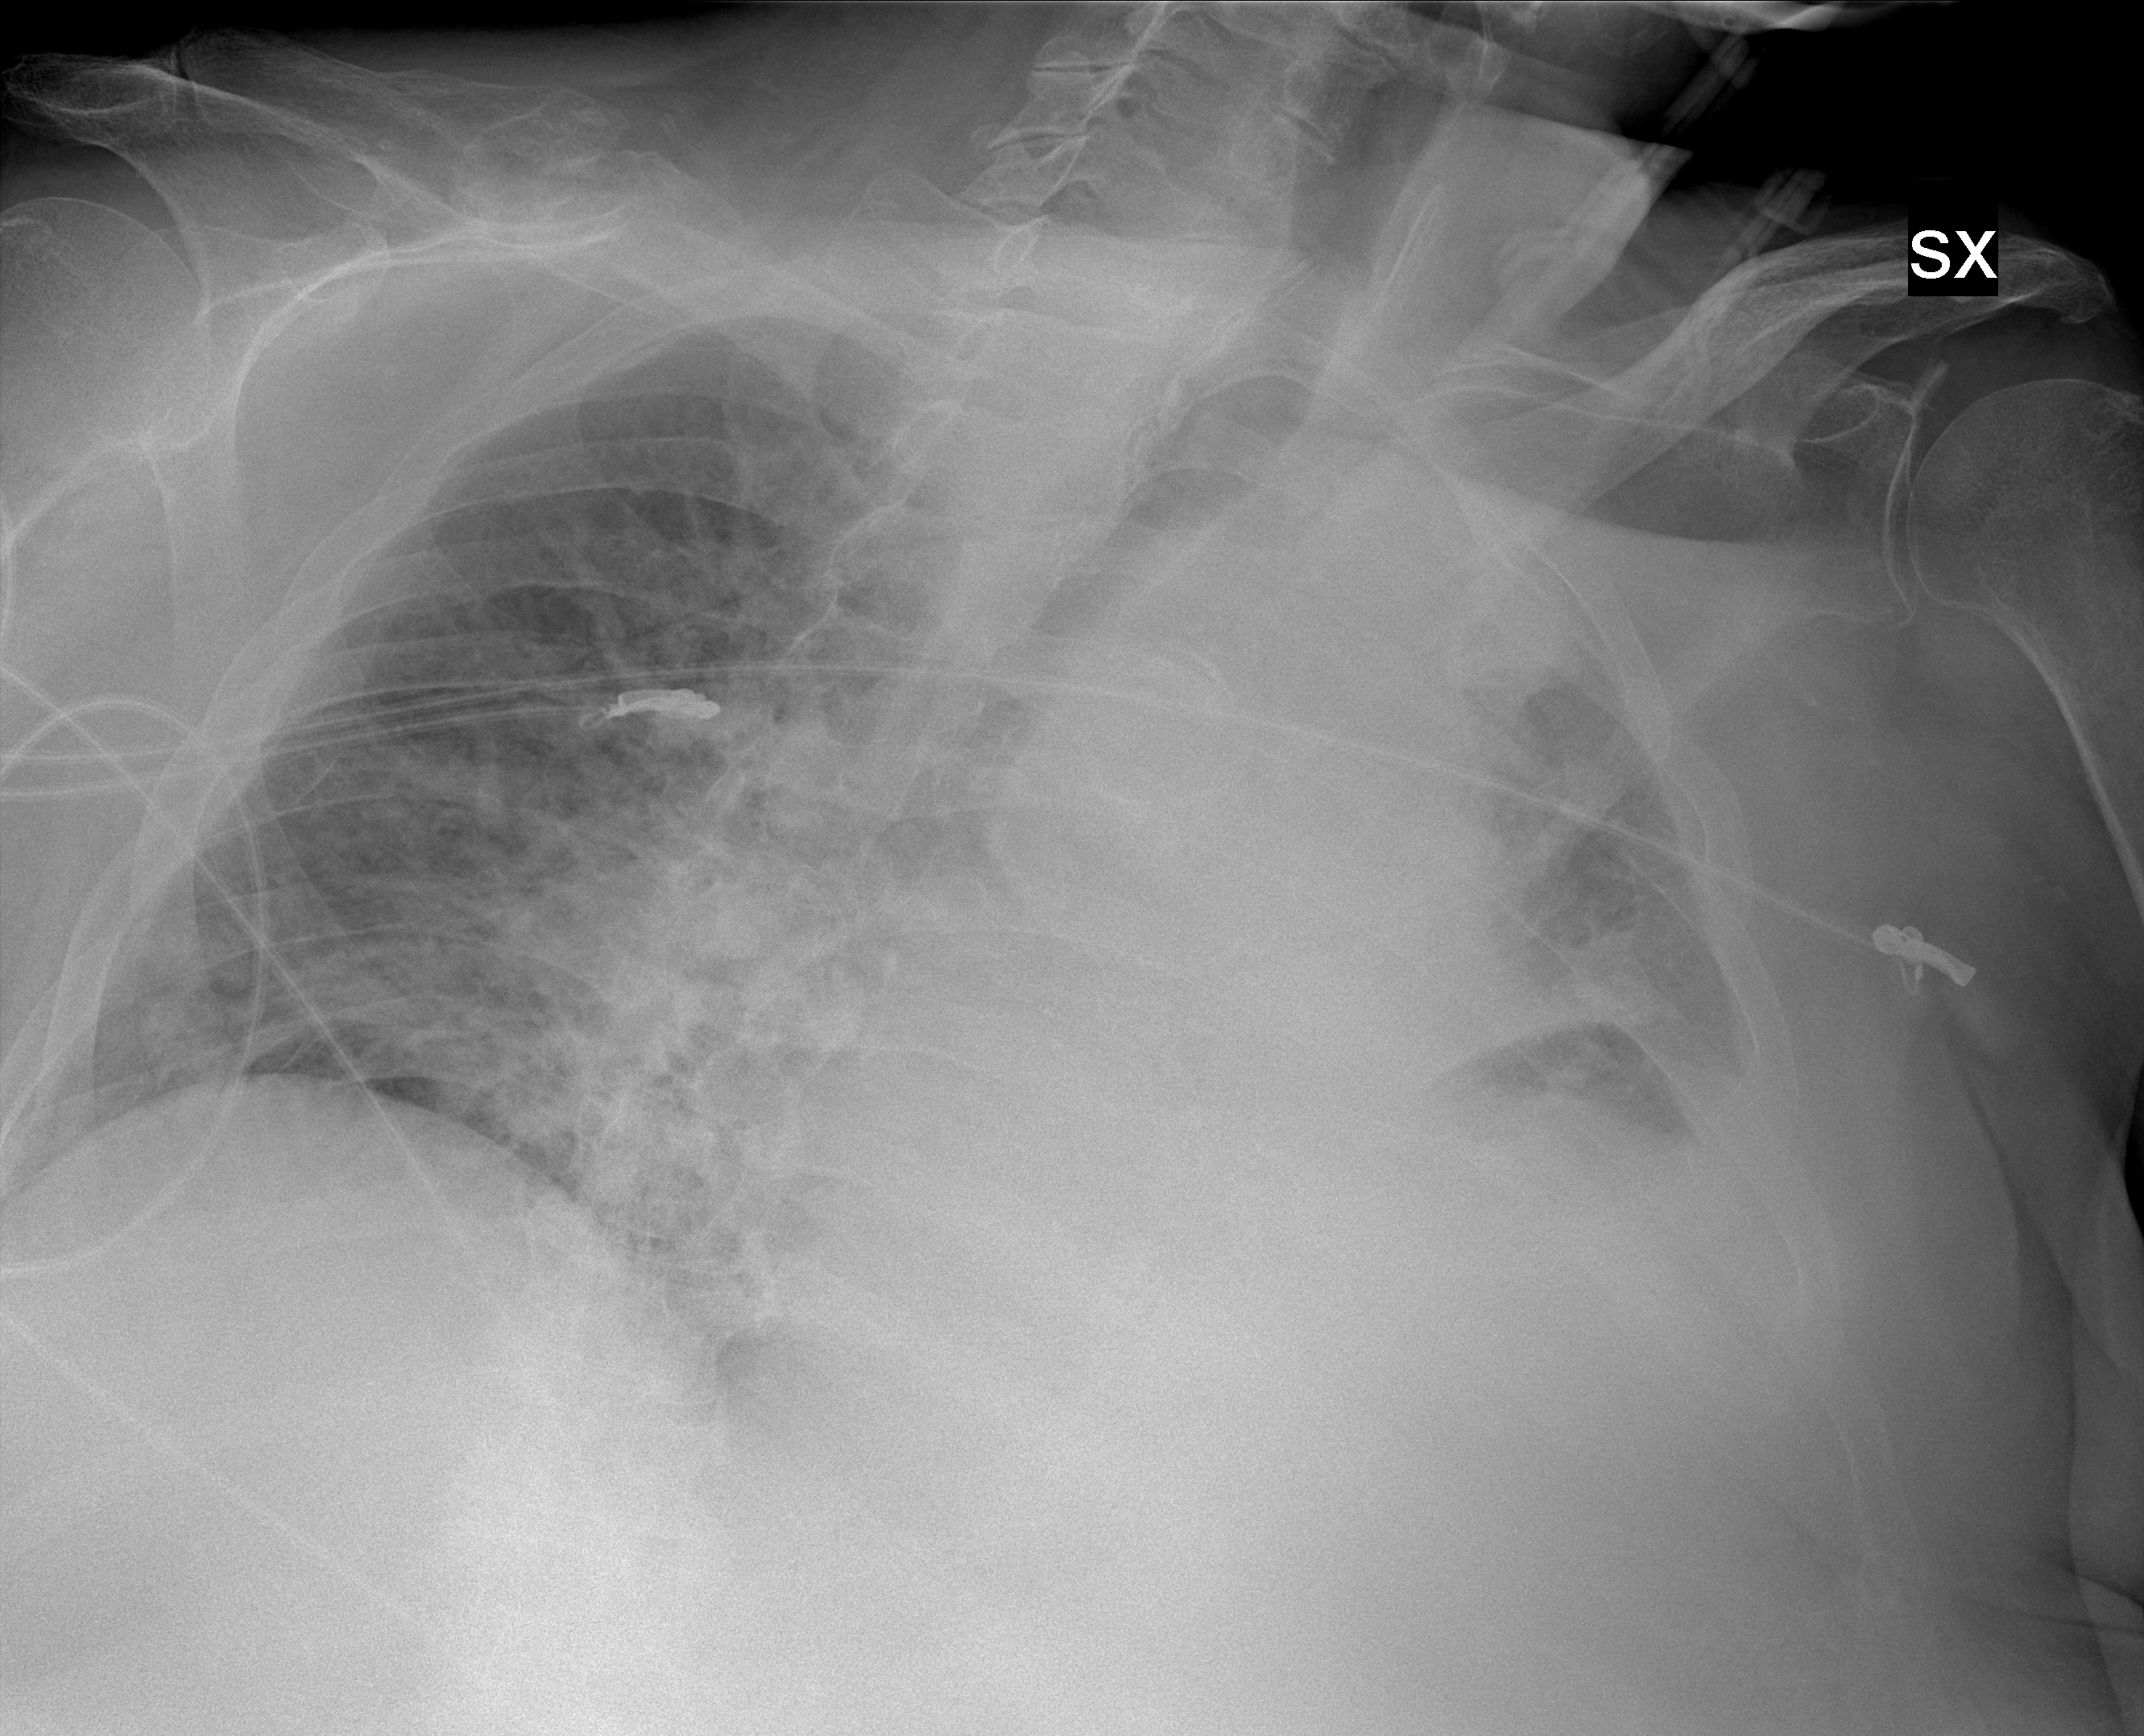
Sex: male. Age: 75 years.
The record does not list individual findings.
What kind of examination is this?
This is a chest radiograph in the anteroposterior (AP) projection.
The patient's COVID-19 swab test came back positive.